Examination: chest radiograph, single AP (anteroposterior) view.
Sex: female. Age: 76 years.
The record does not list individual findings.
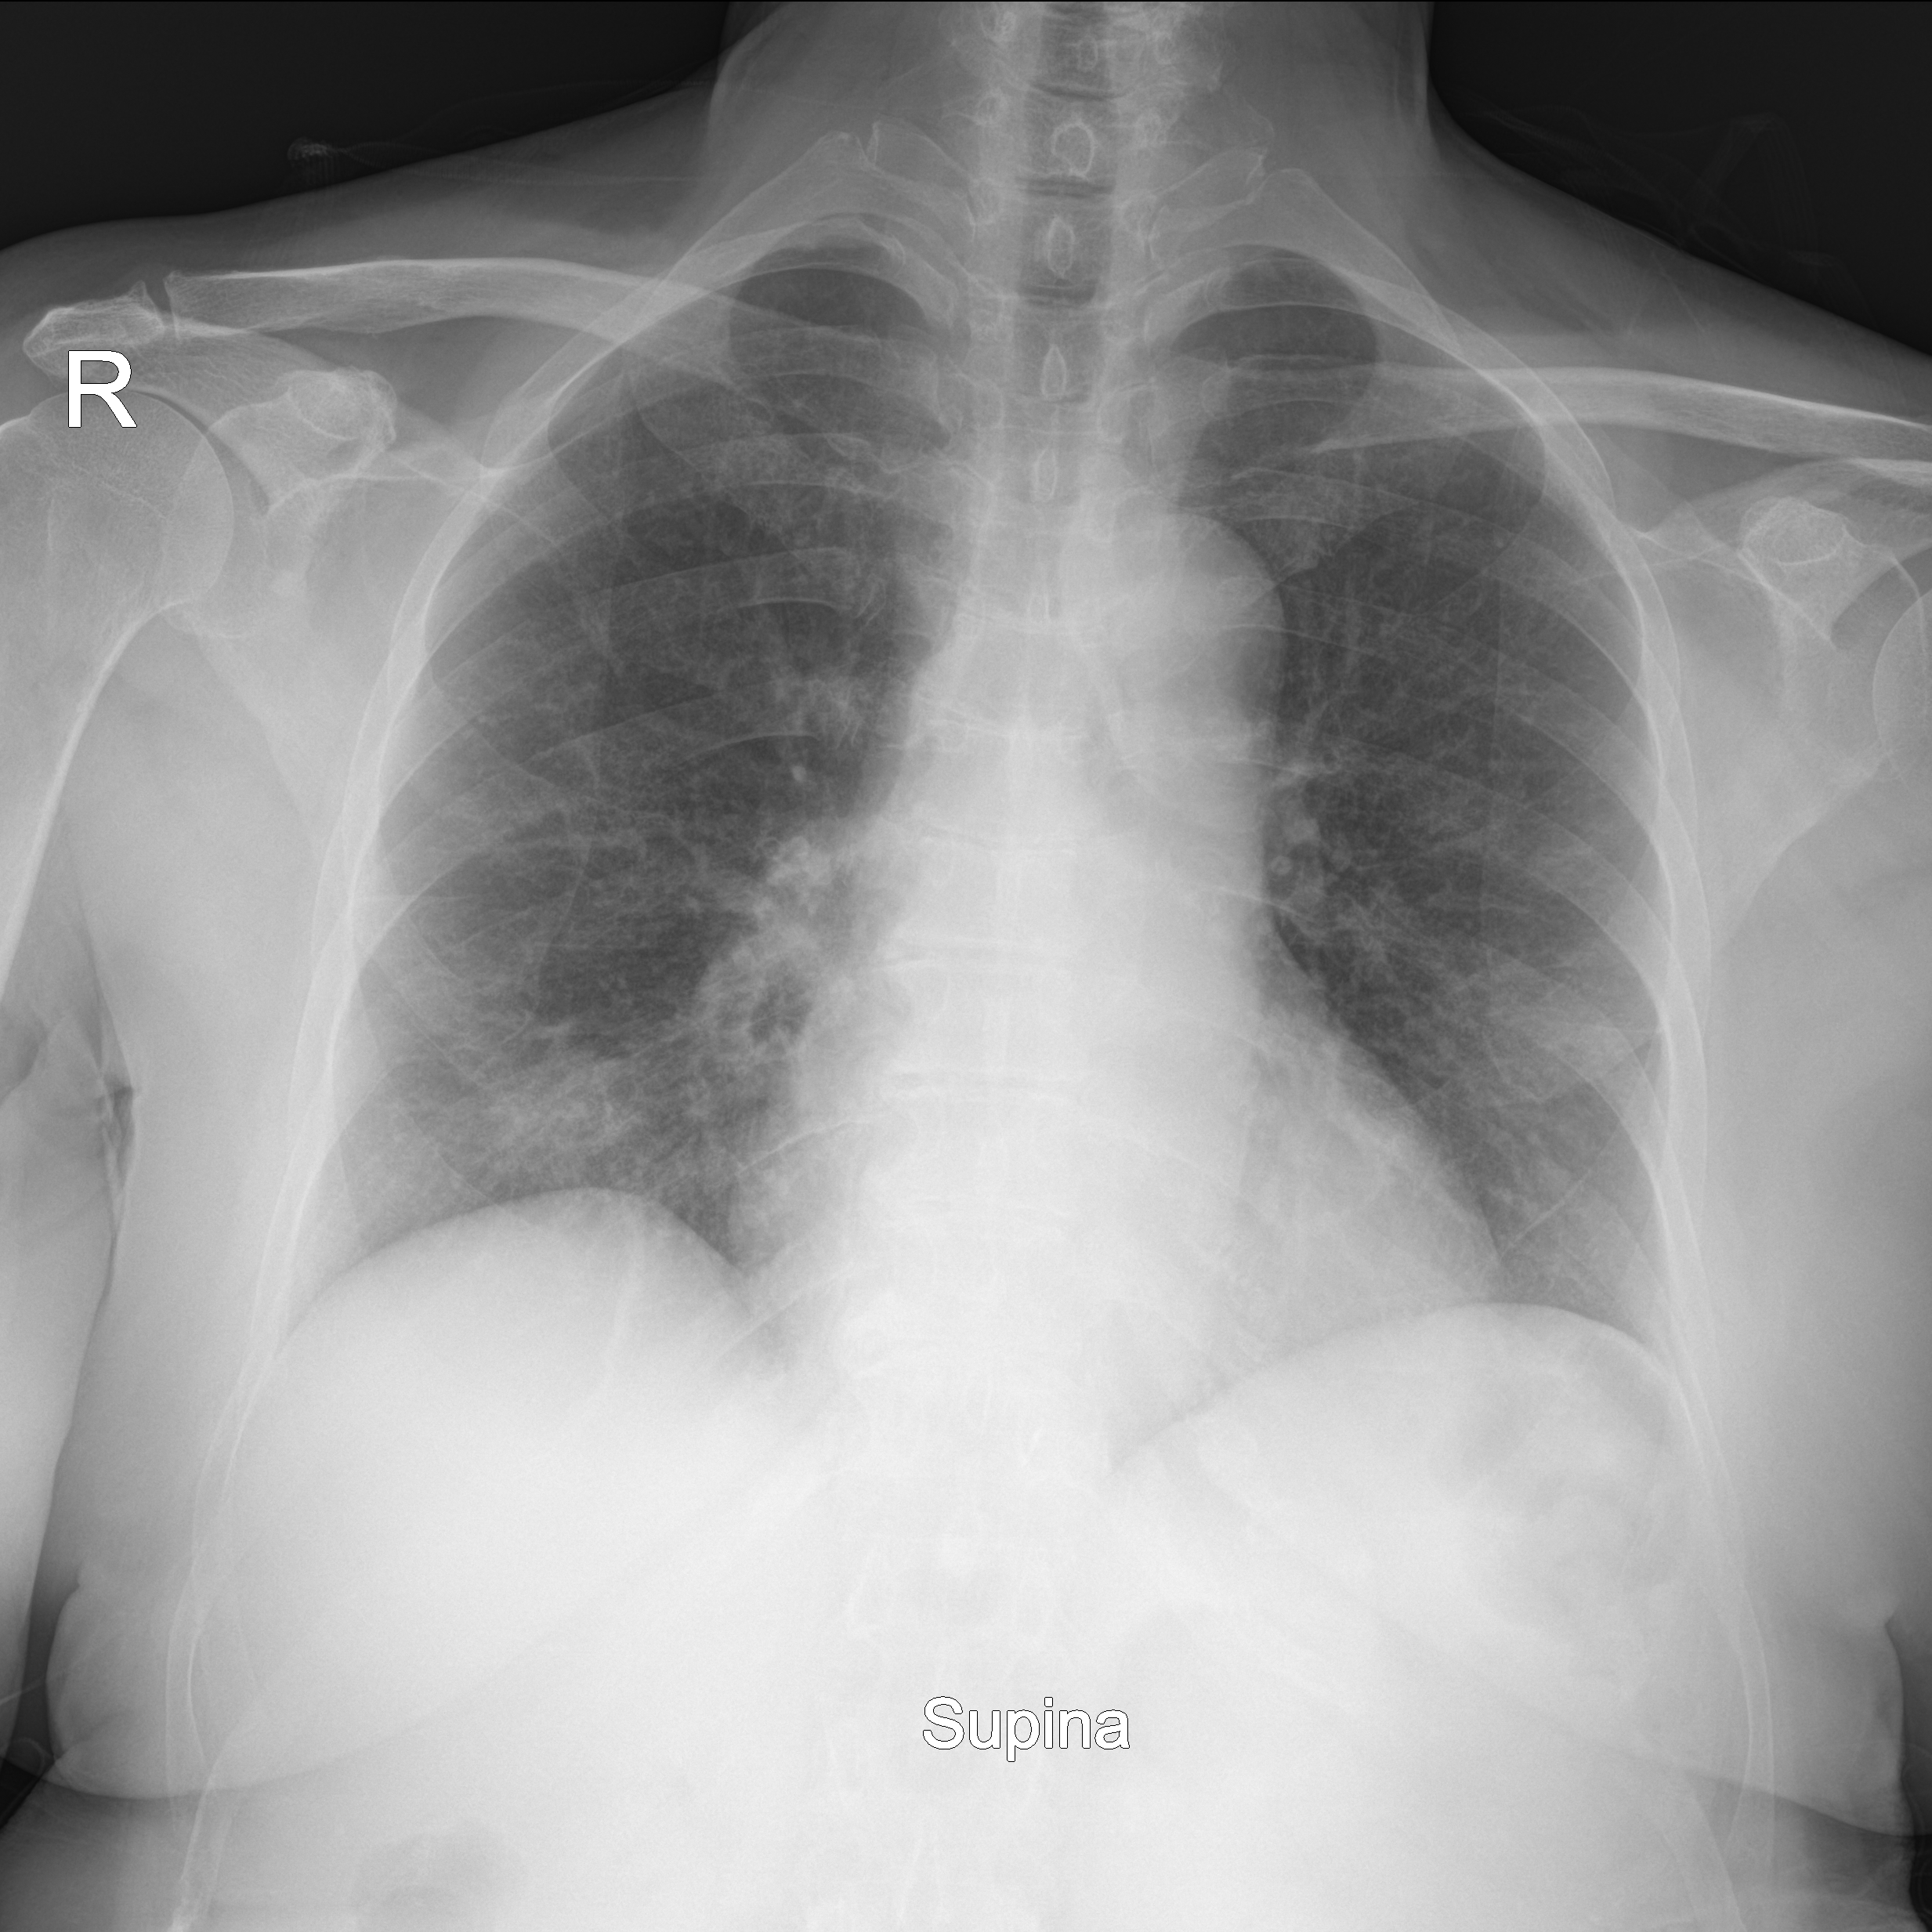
Laboratory testing of a nasopharyngeal swab was positive for SARS-CoV-2.